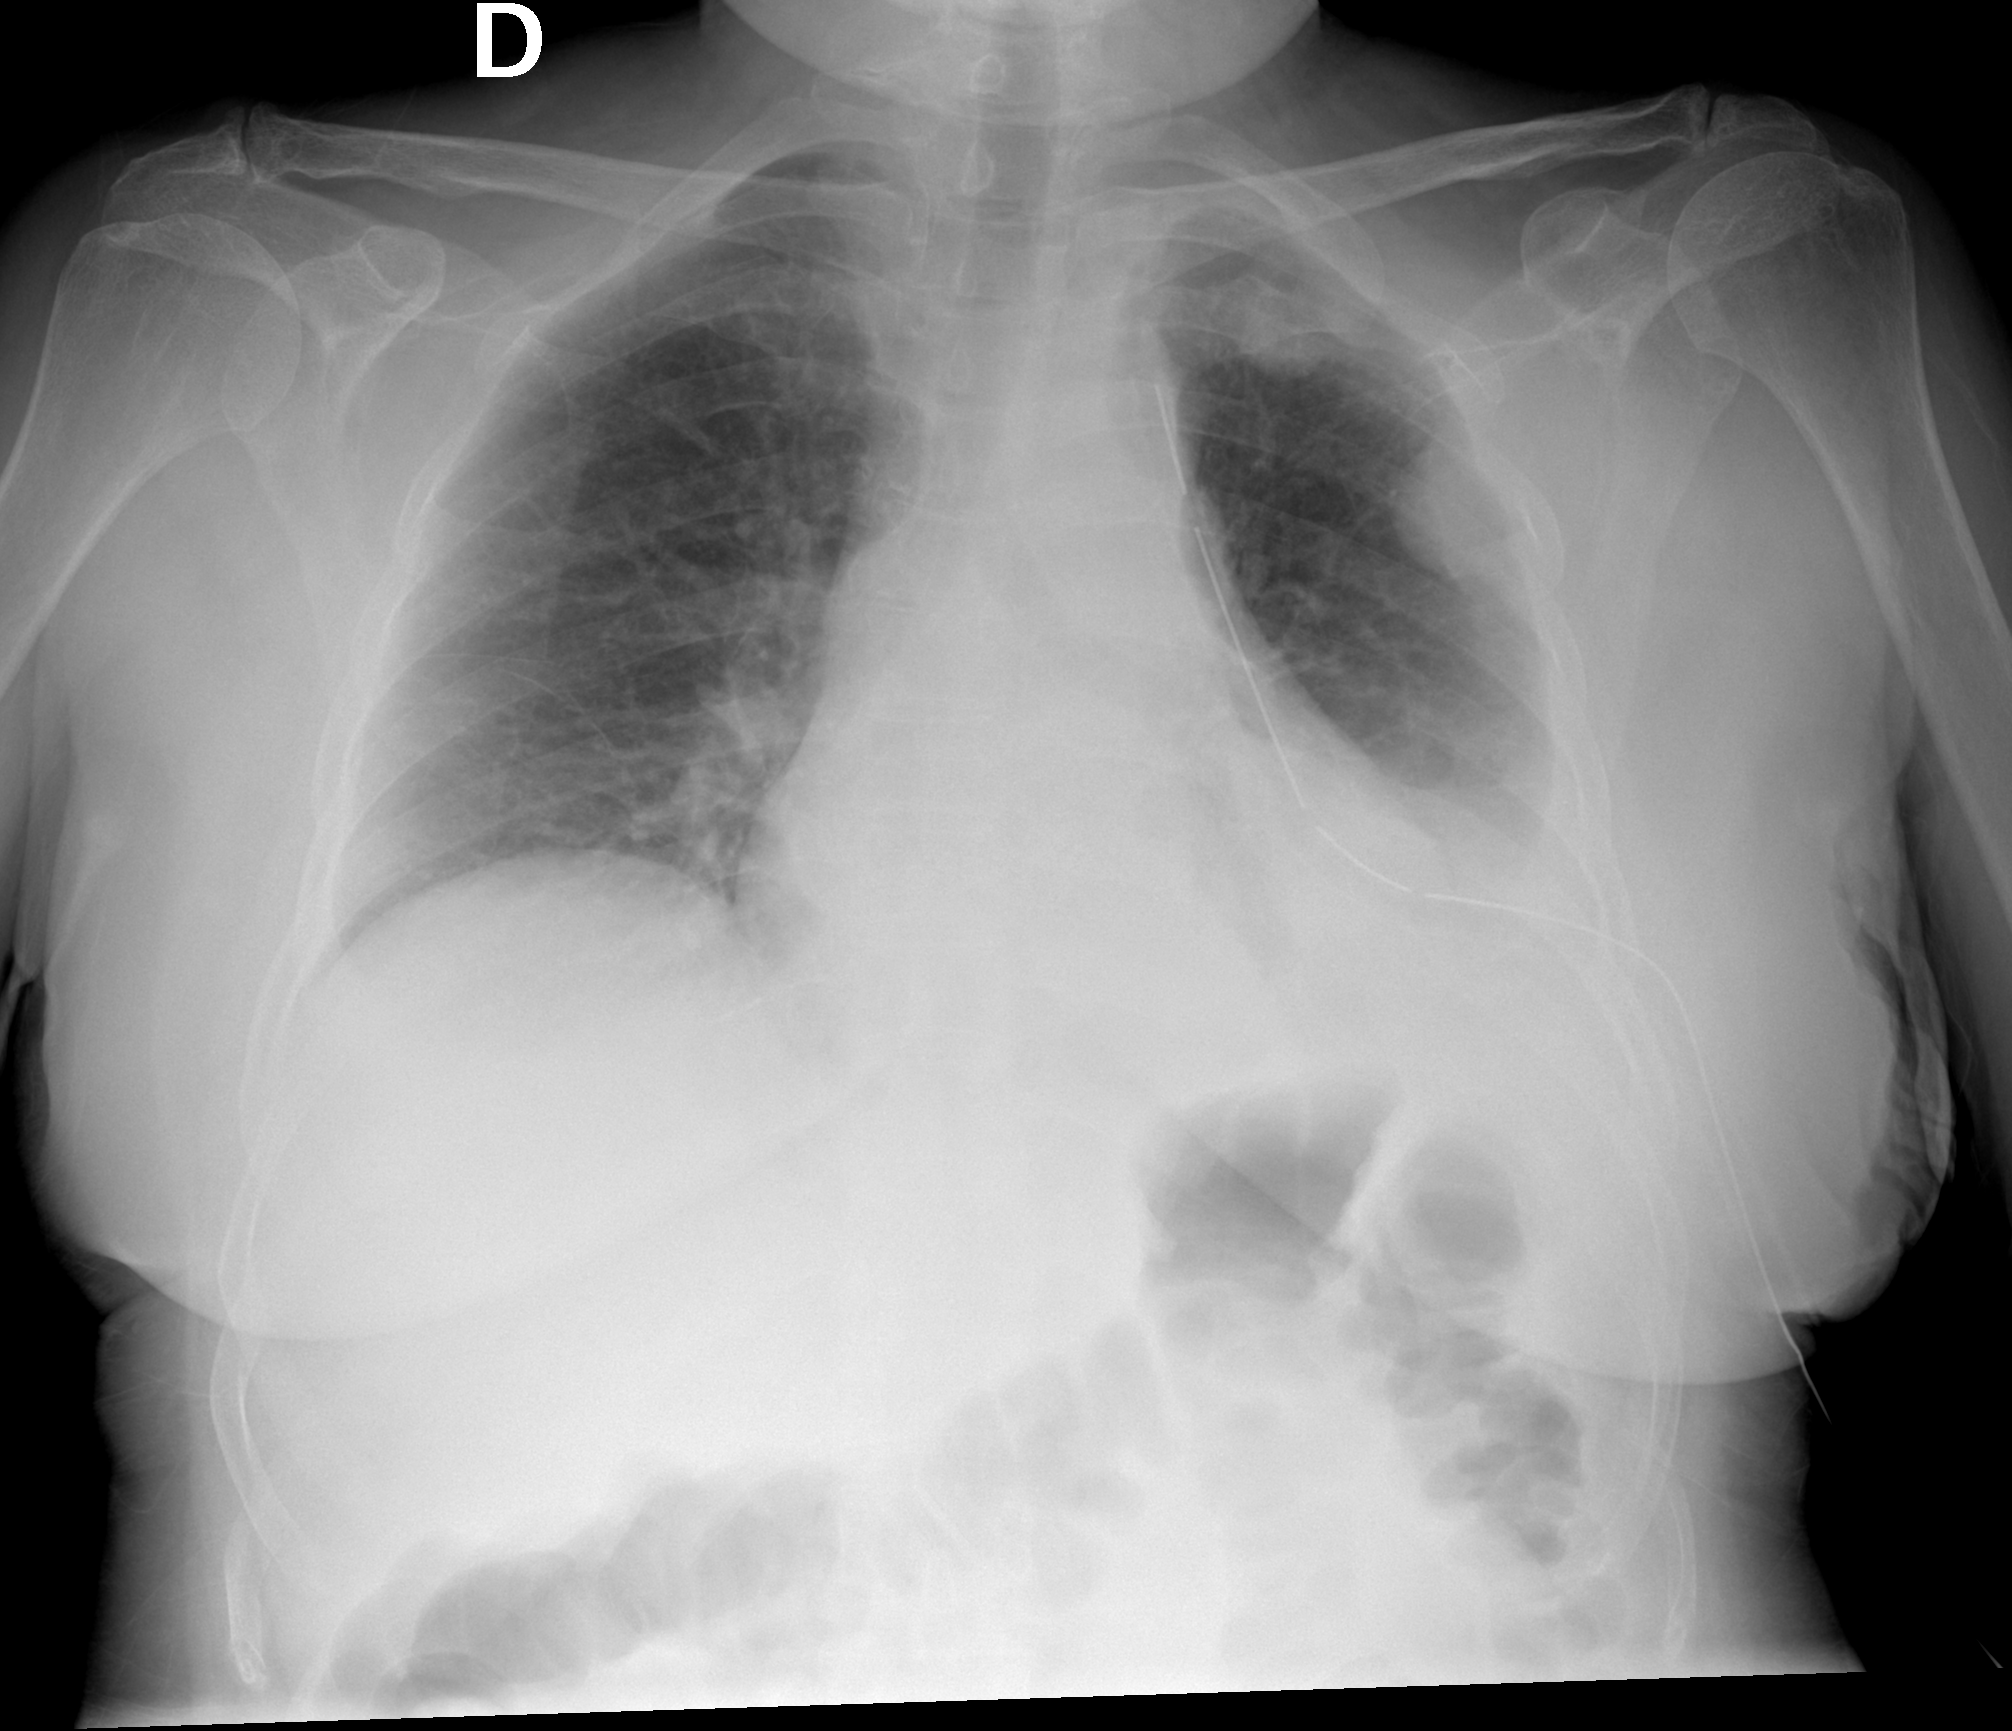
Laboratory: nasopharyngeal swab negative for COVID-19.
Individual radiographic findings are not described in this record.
Chest radiograph, AP (anteroposterior) view.
At least one radiological finding was recorded.